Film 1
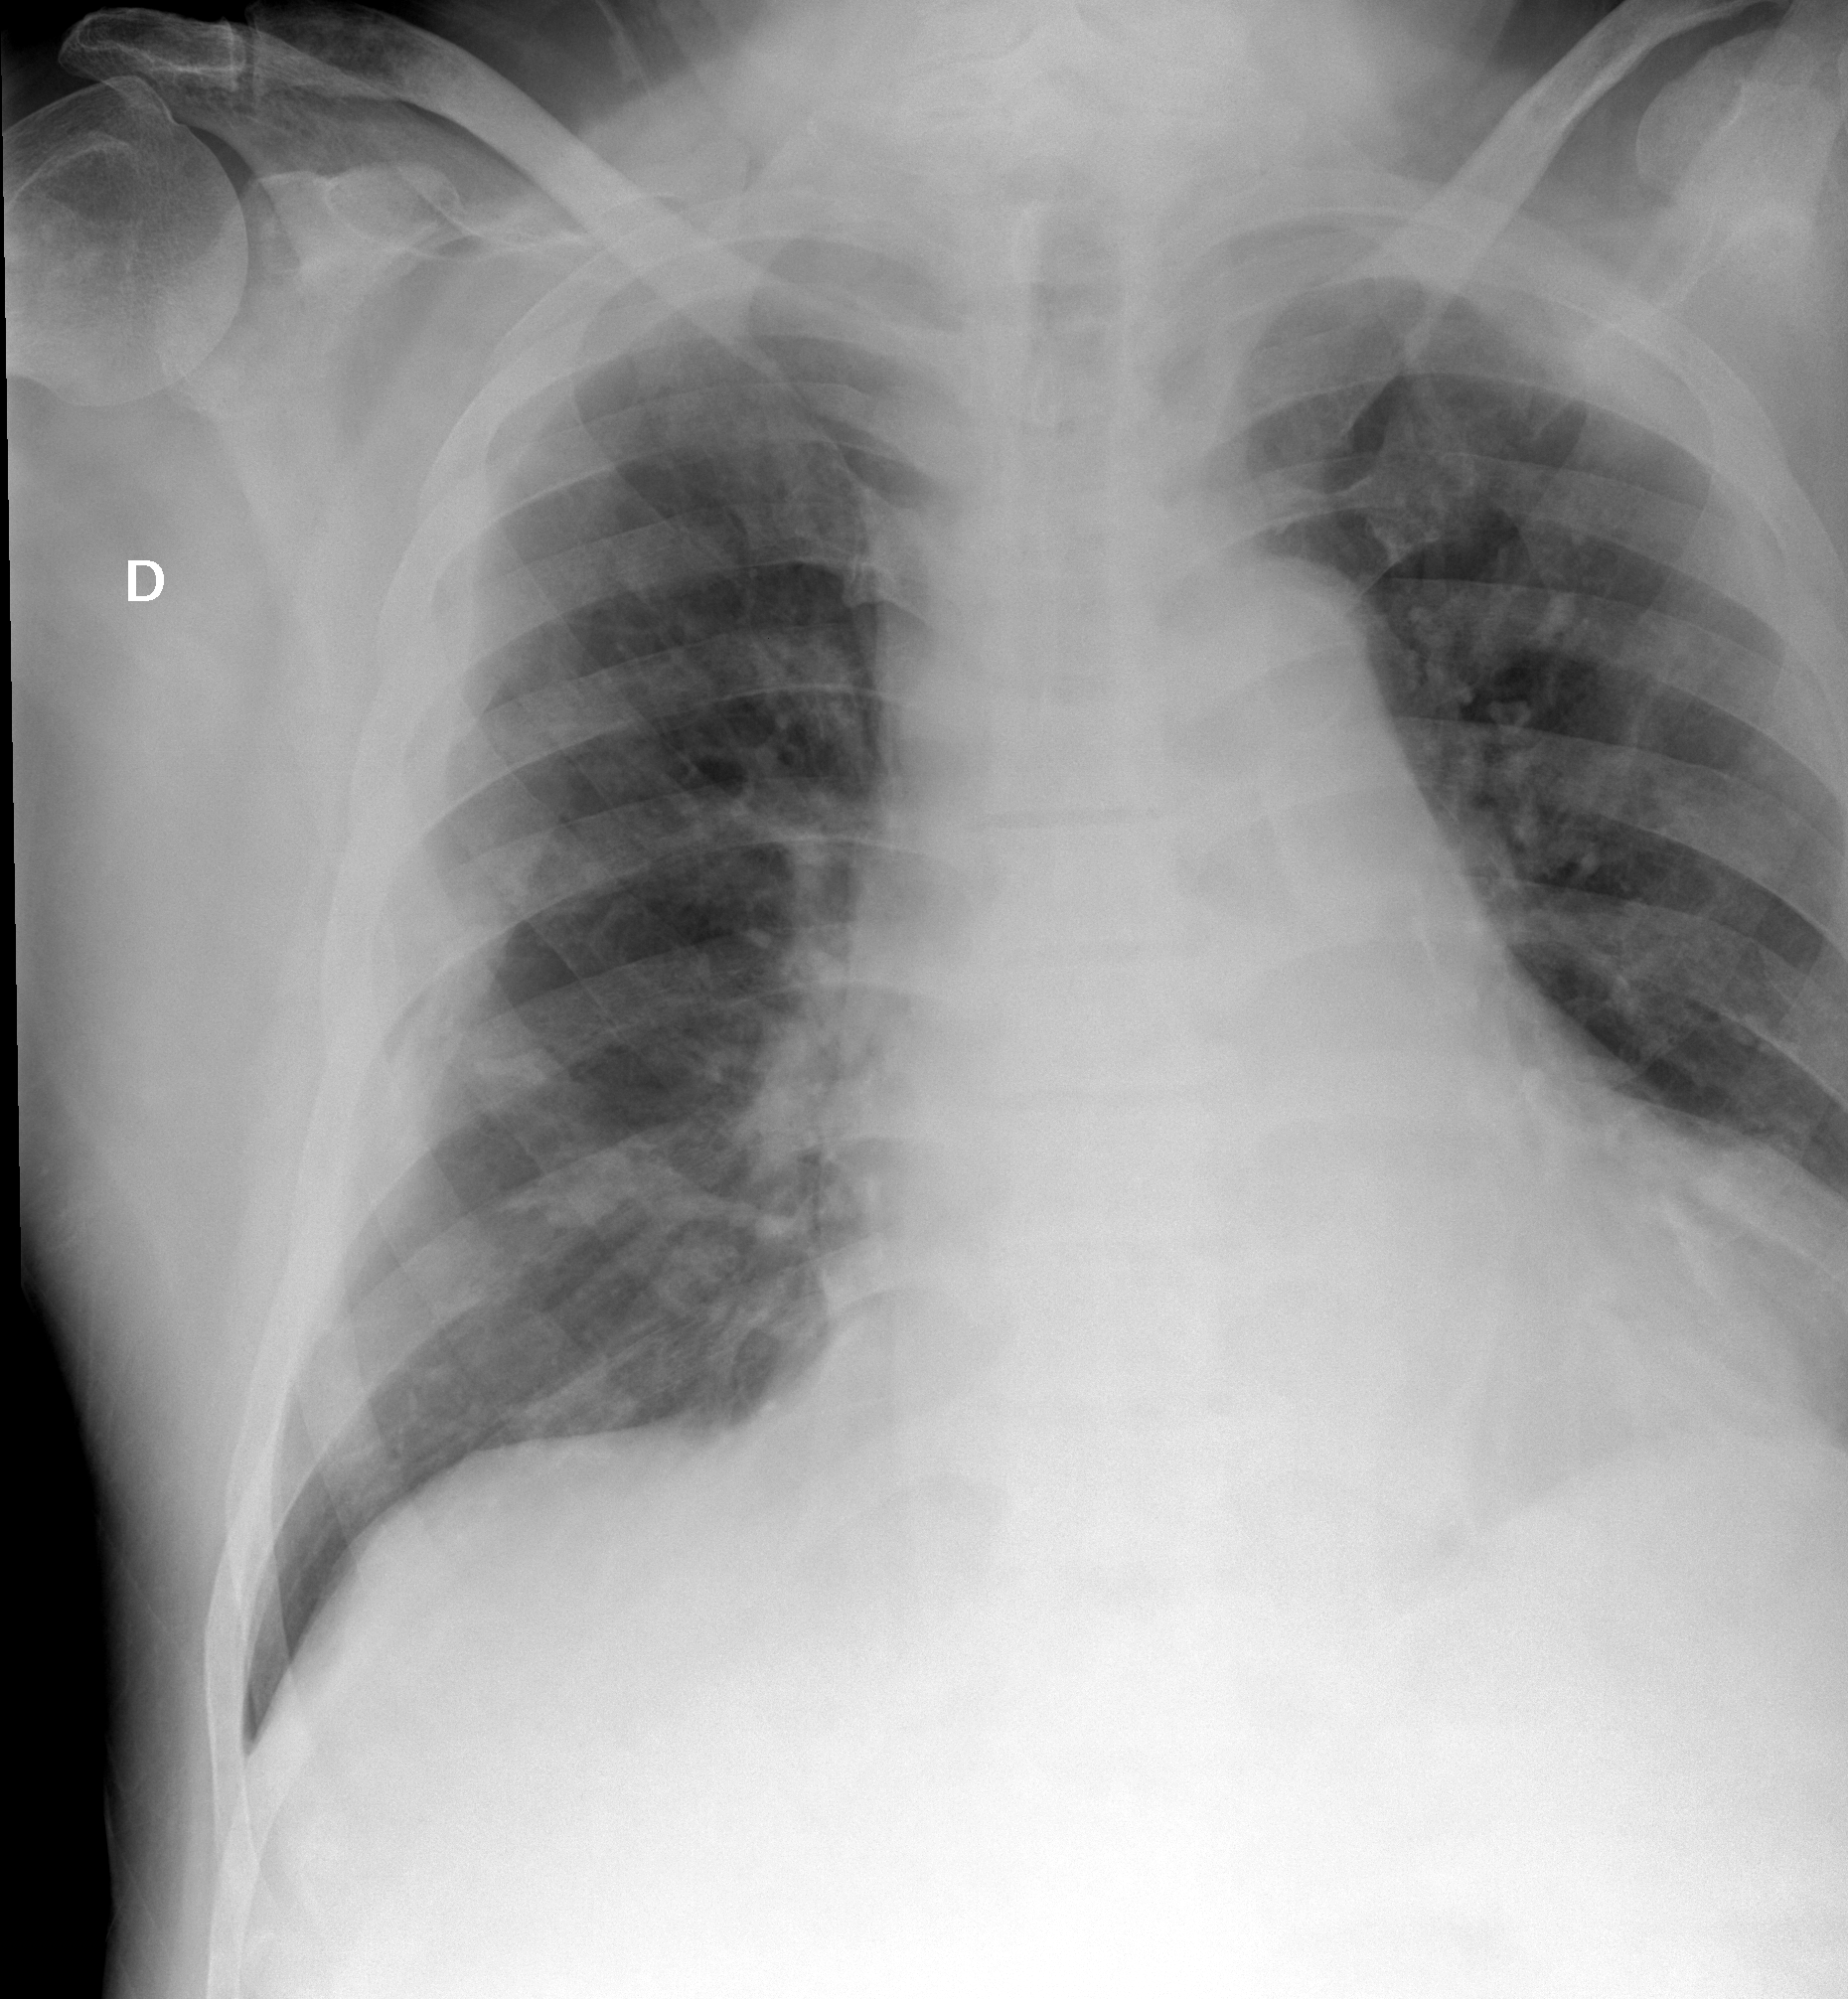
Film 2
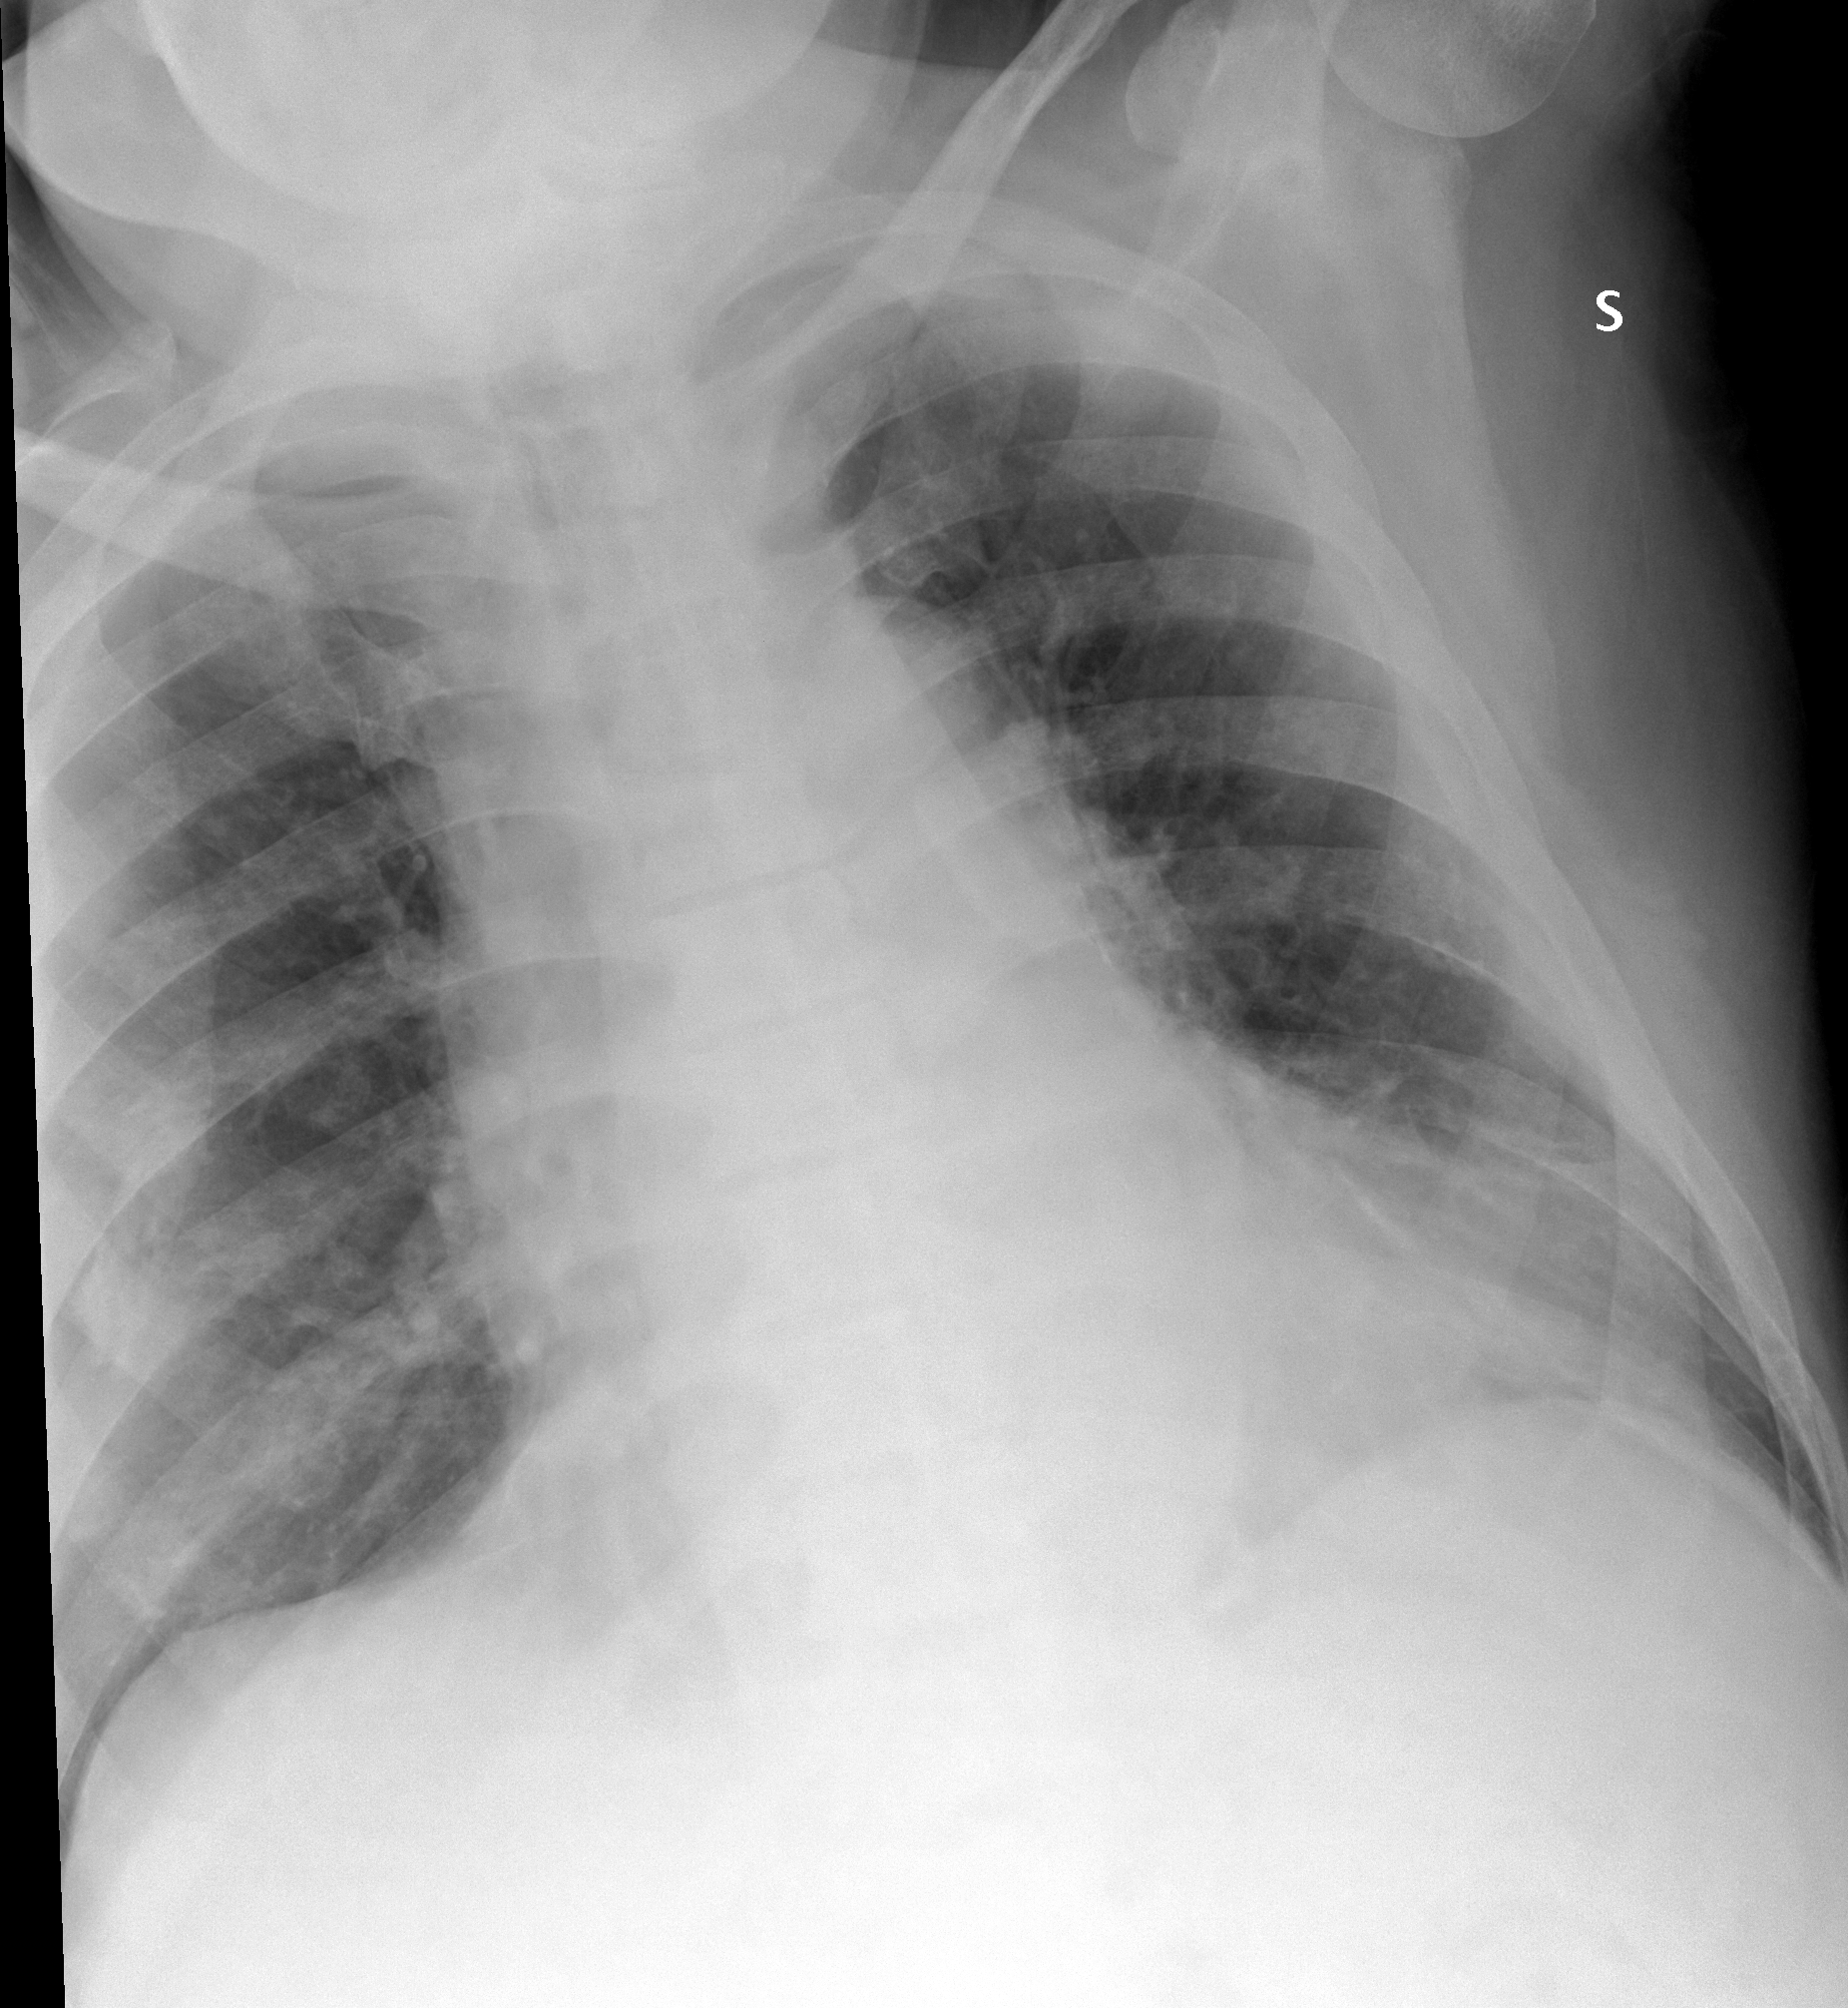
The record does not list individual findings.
Examination: chest radiography. Views: AP (Film 1), AP (Film 2).
The patient tested negative for COVID-19 on a nasopharyngeal swab.